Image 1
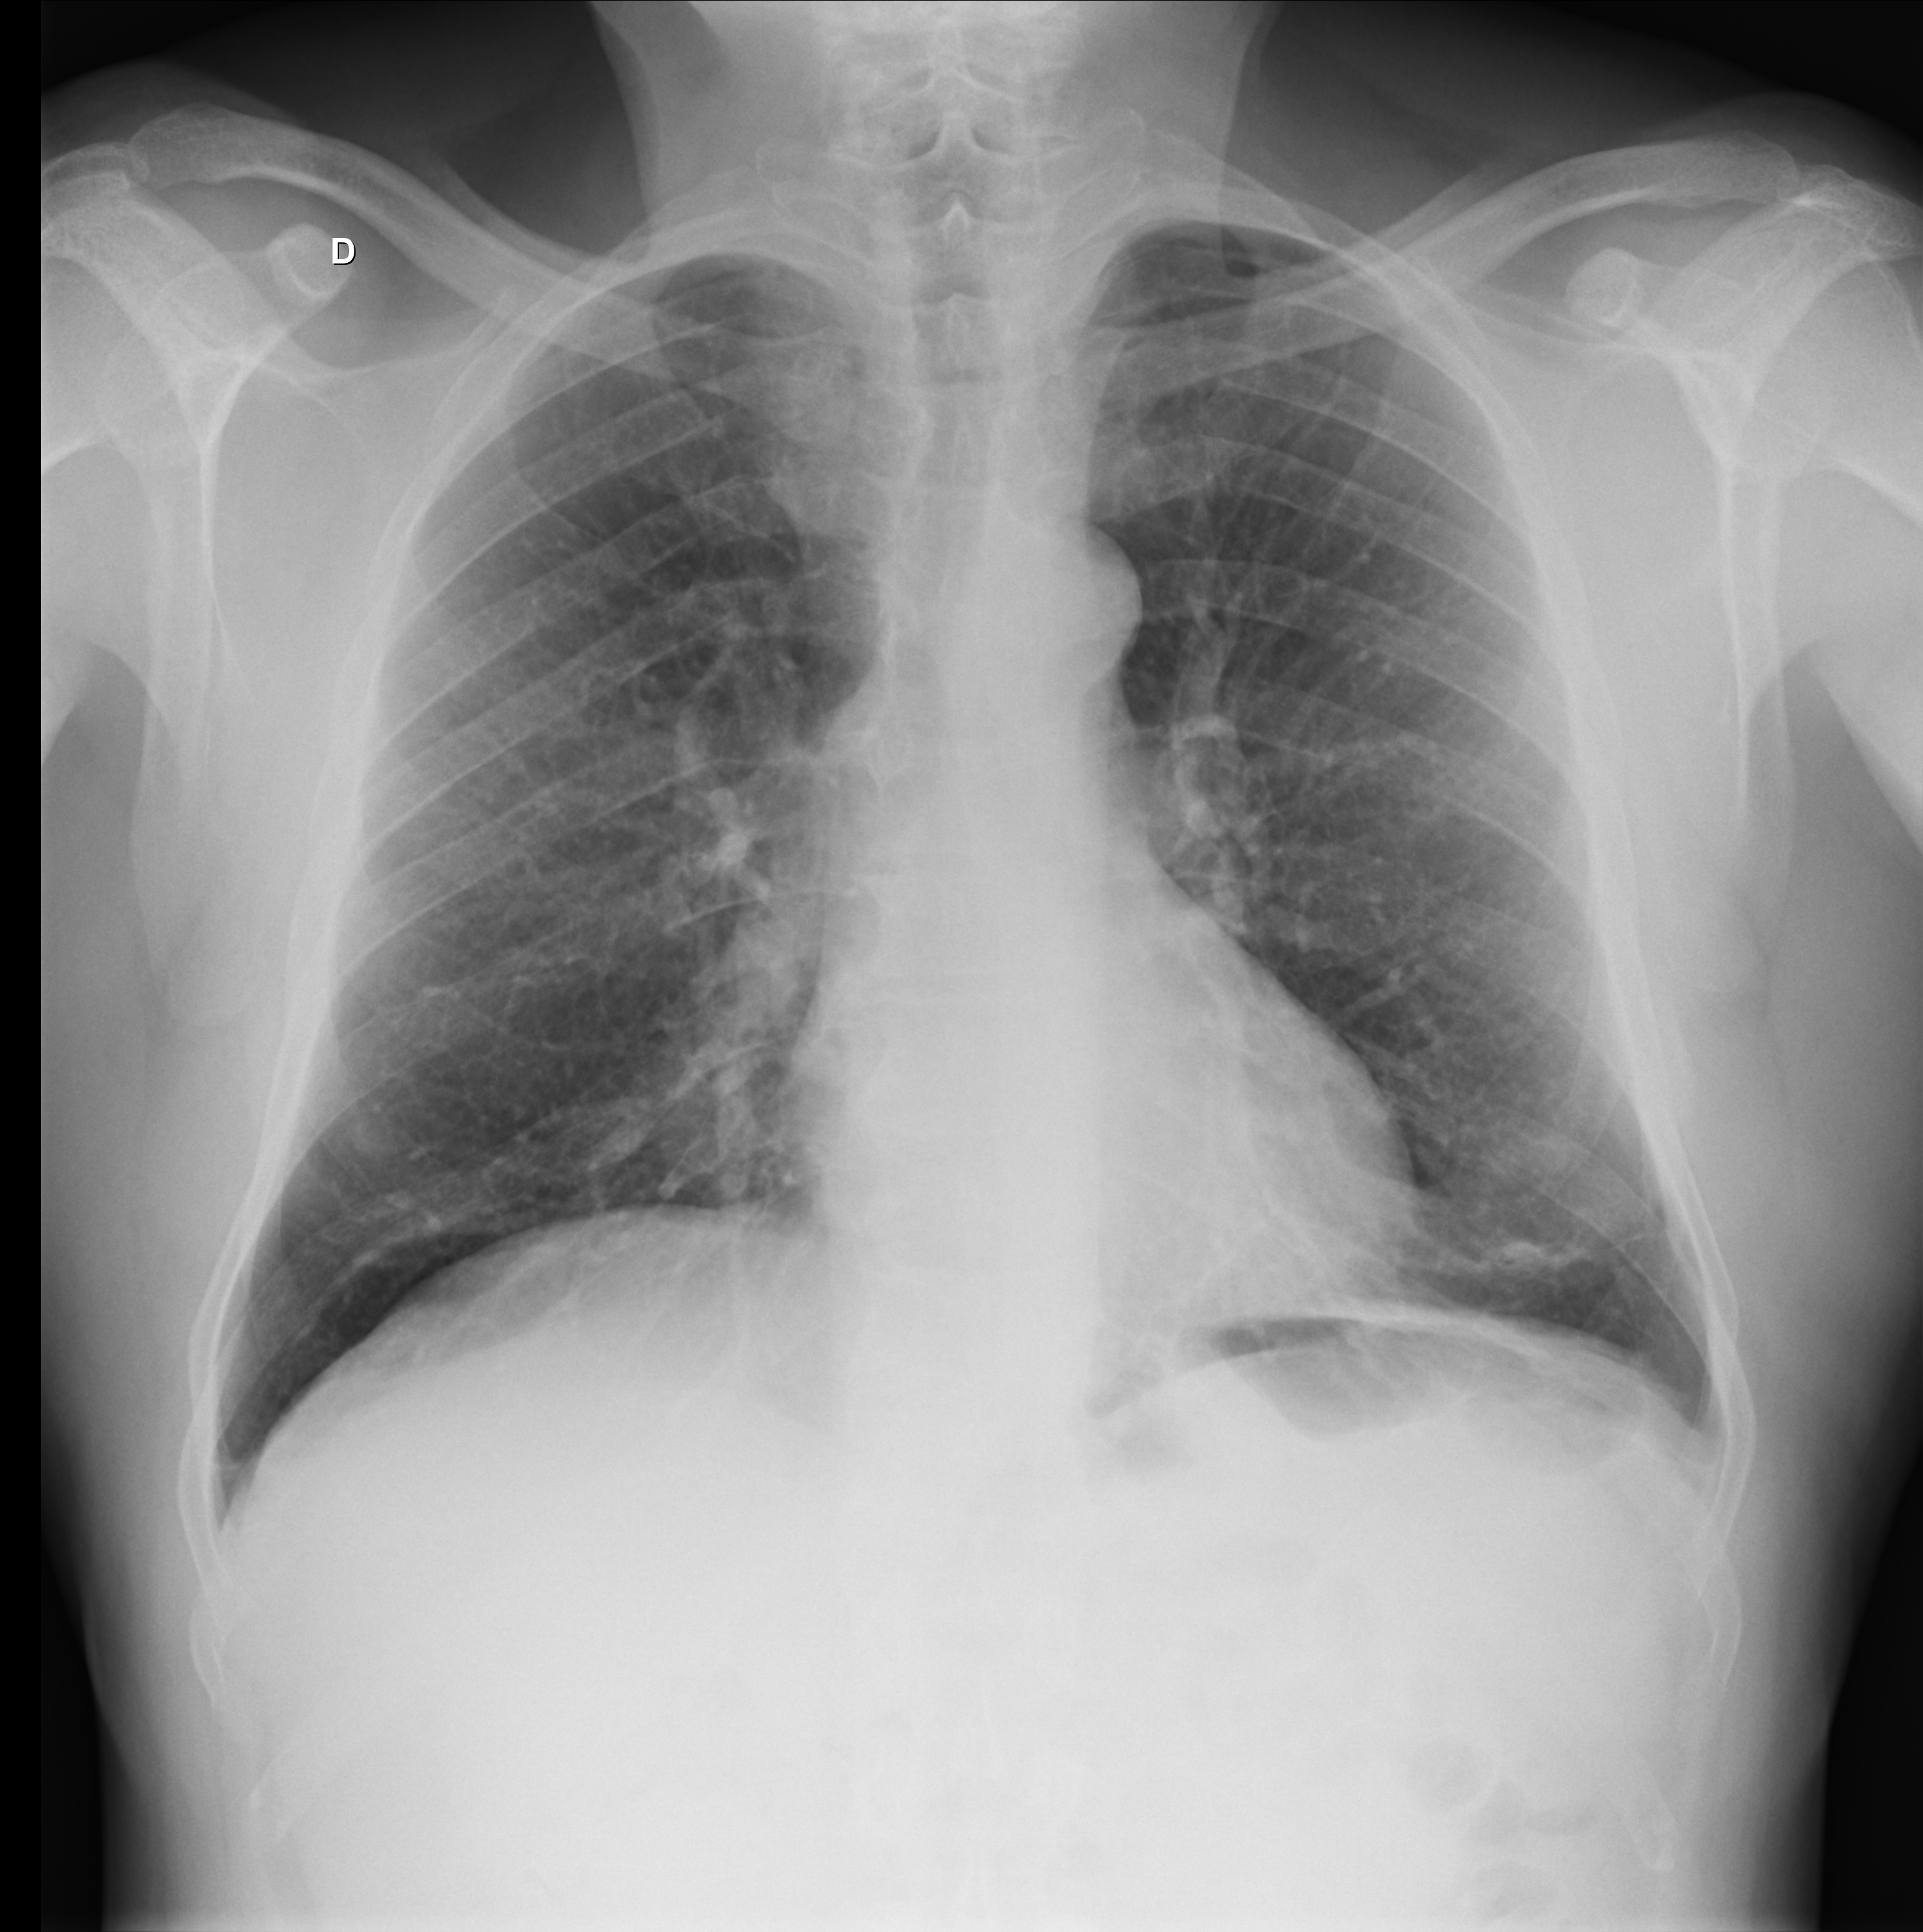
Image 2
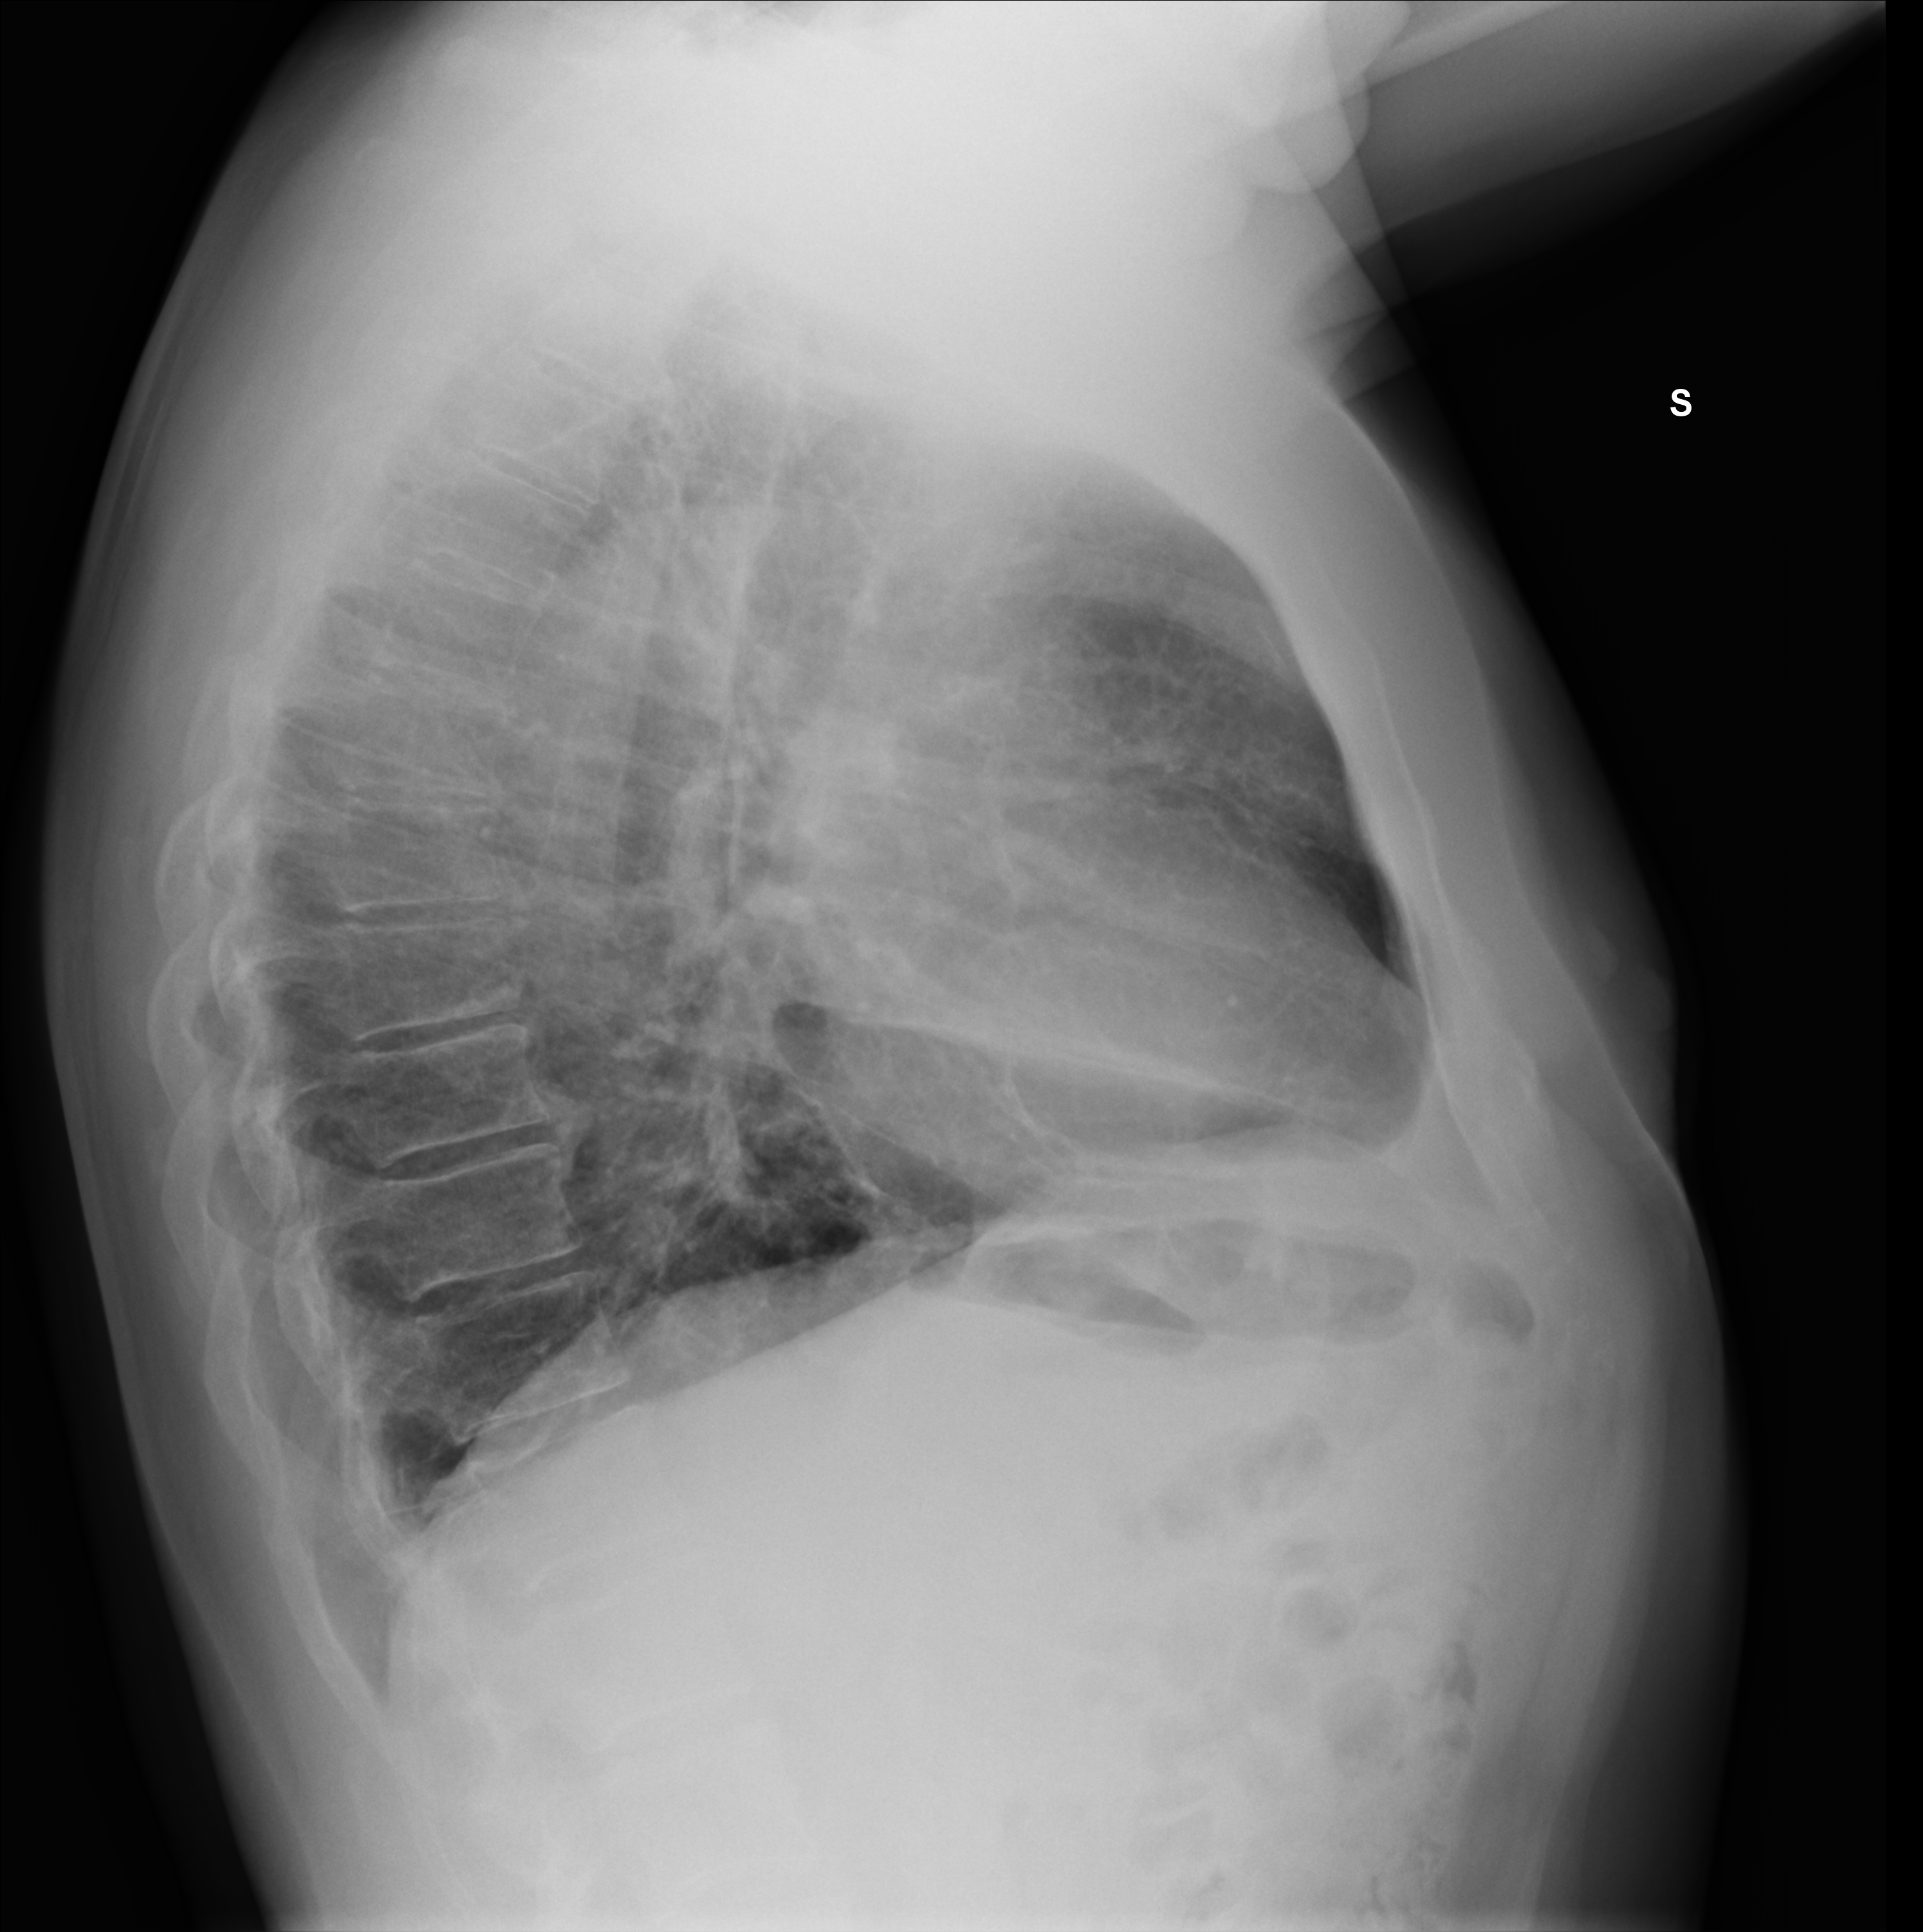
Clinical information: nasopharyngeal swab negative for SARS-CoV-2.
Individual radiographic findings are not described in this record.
Chest radiographs from one examination: PA (Image 1), lateral (Image 2).
No apparent lung abnormality was recorded.